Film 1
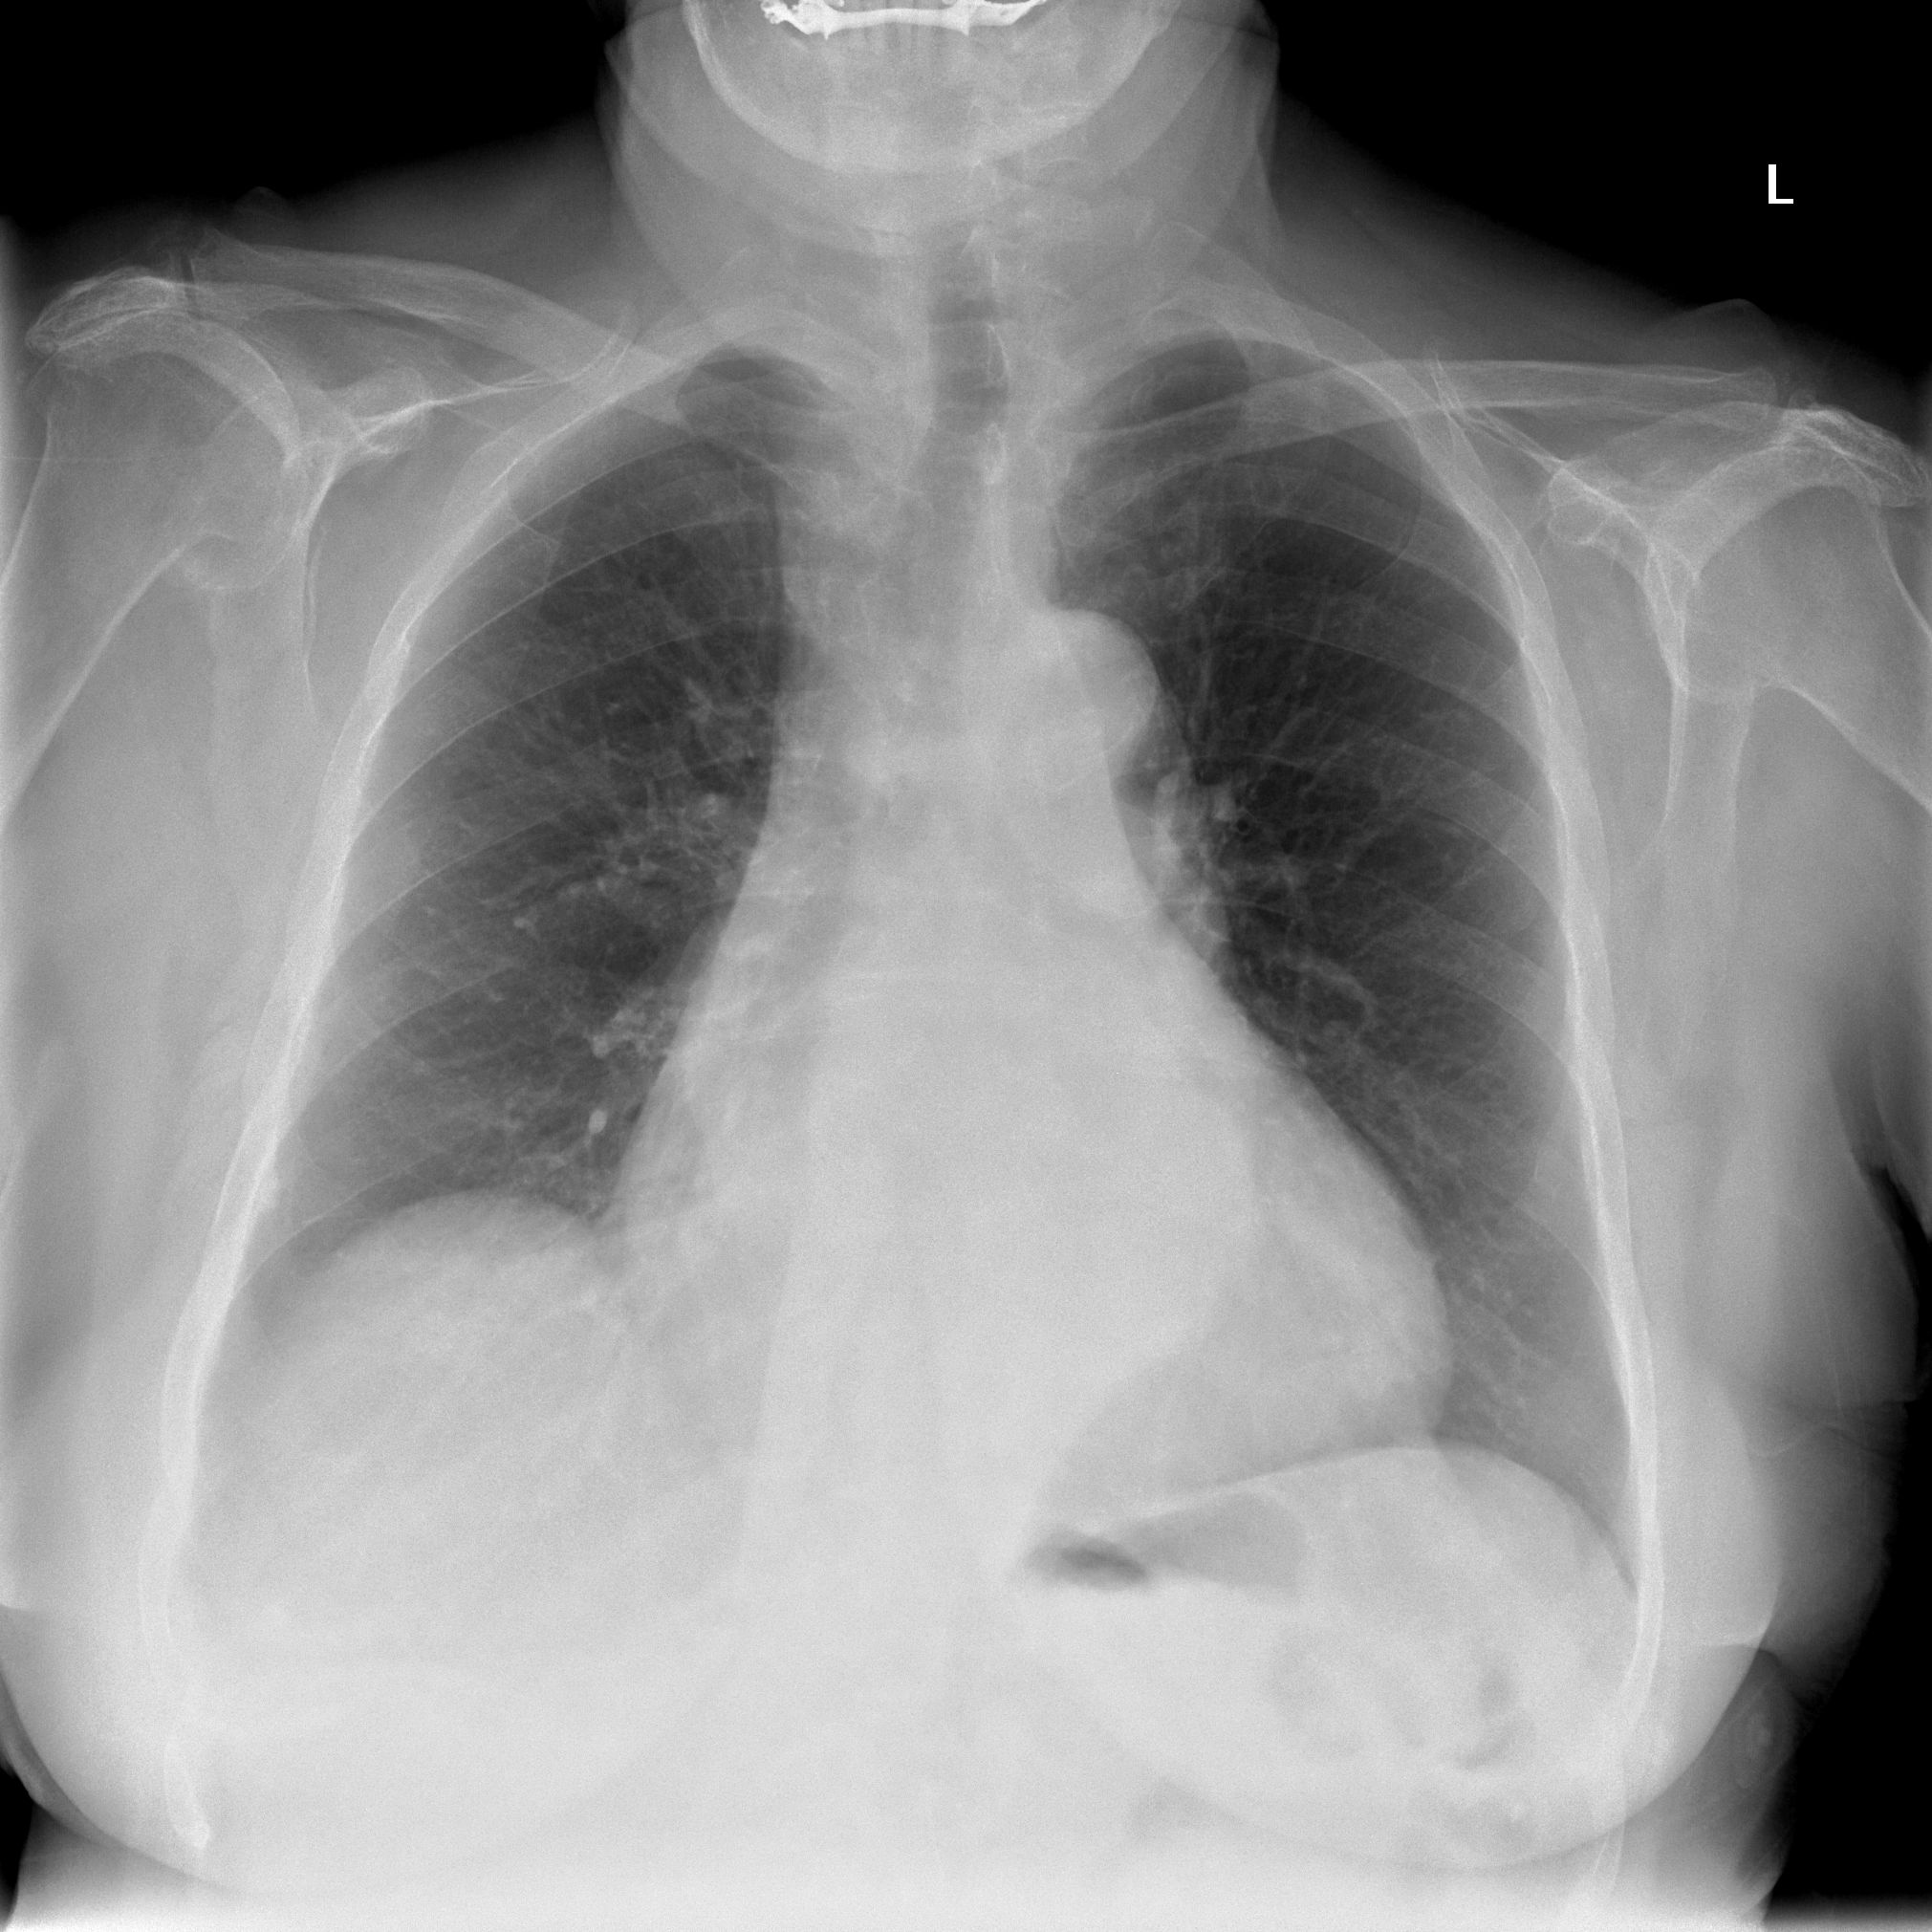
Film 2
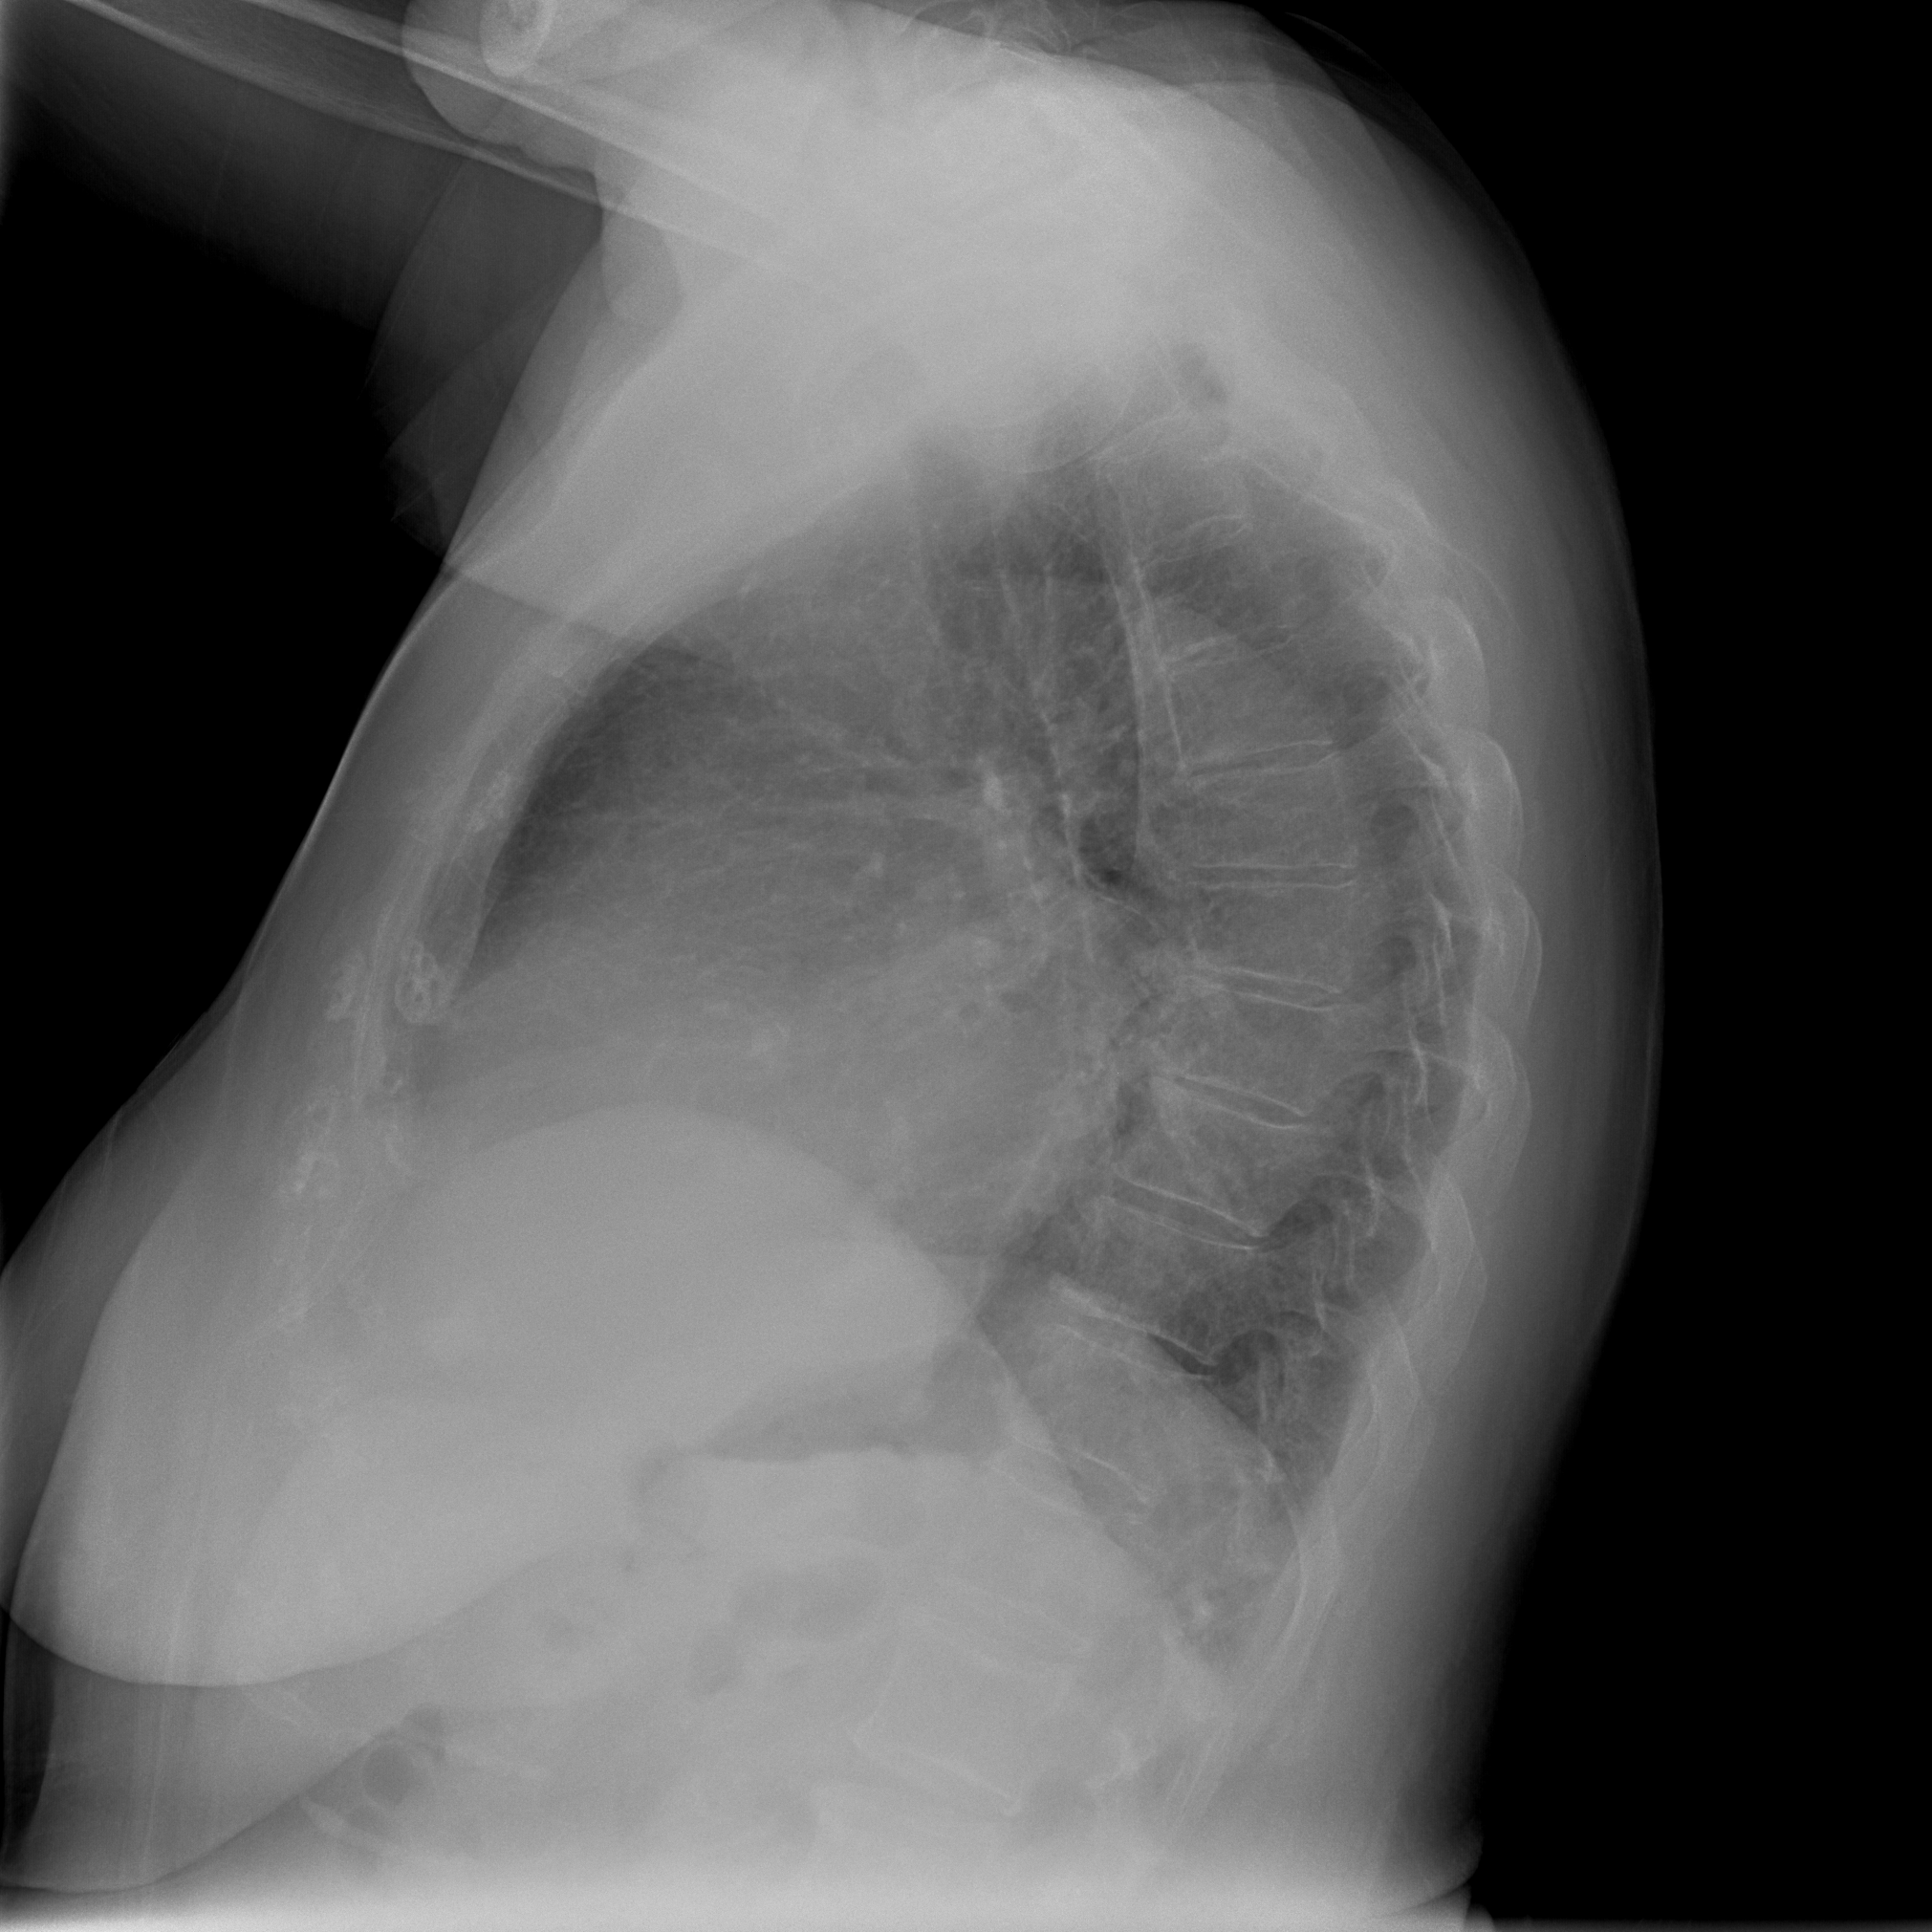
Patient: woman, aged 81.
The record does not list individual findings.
Two chest films of the same patient: PA (Film 1), lateral (Film 2).
SARS-CoV-2 swab:
Positive (virus detected).
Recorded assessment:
No apparent lung abnormality.